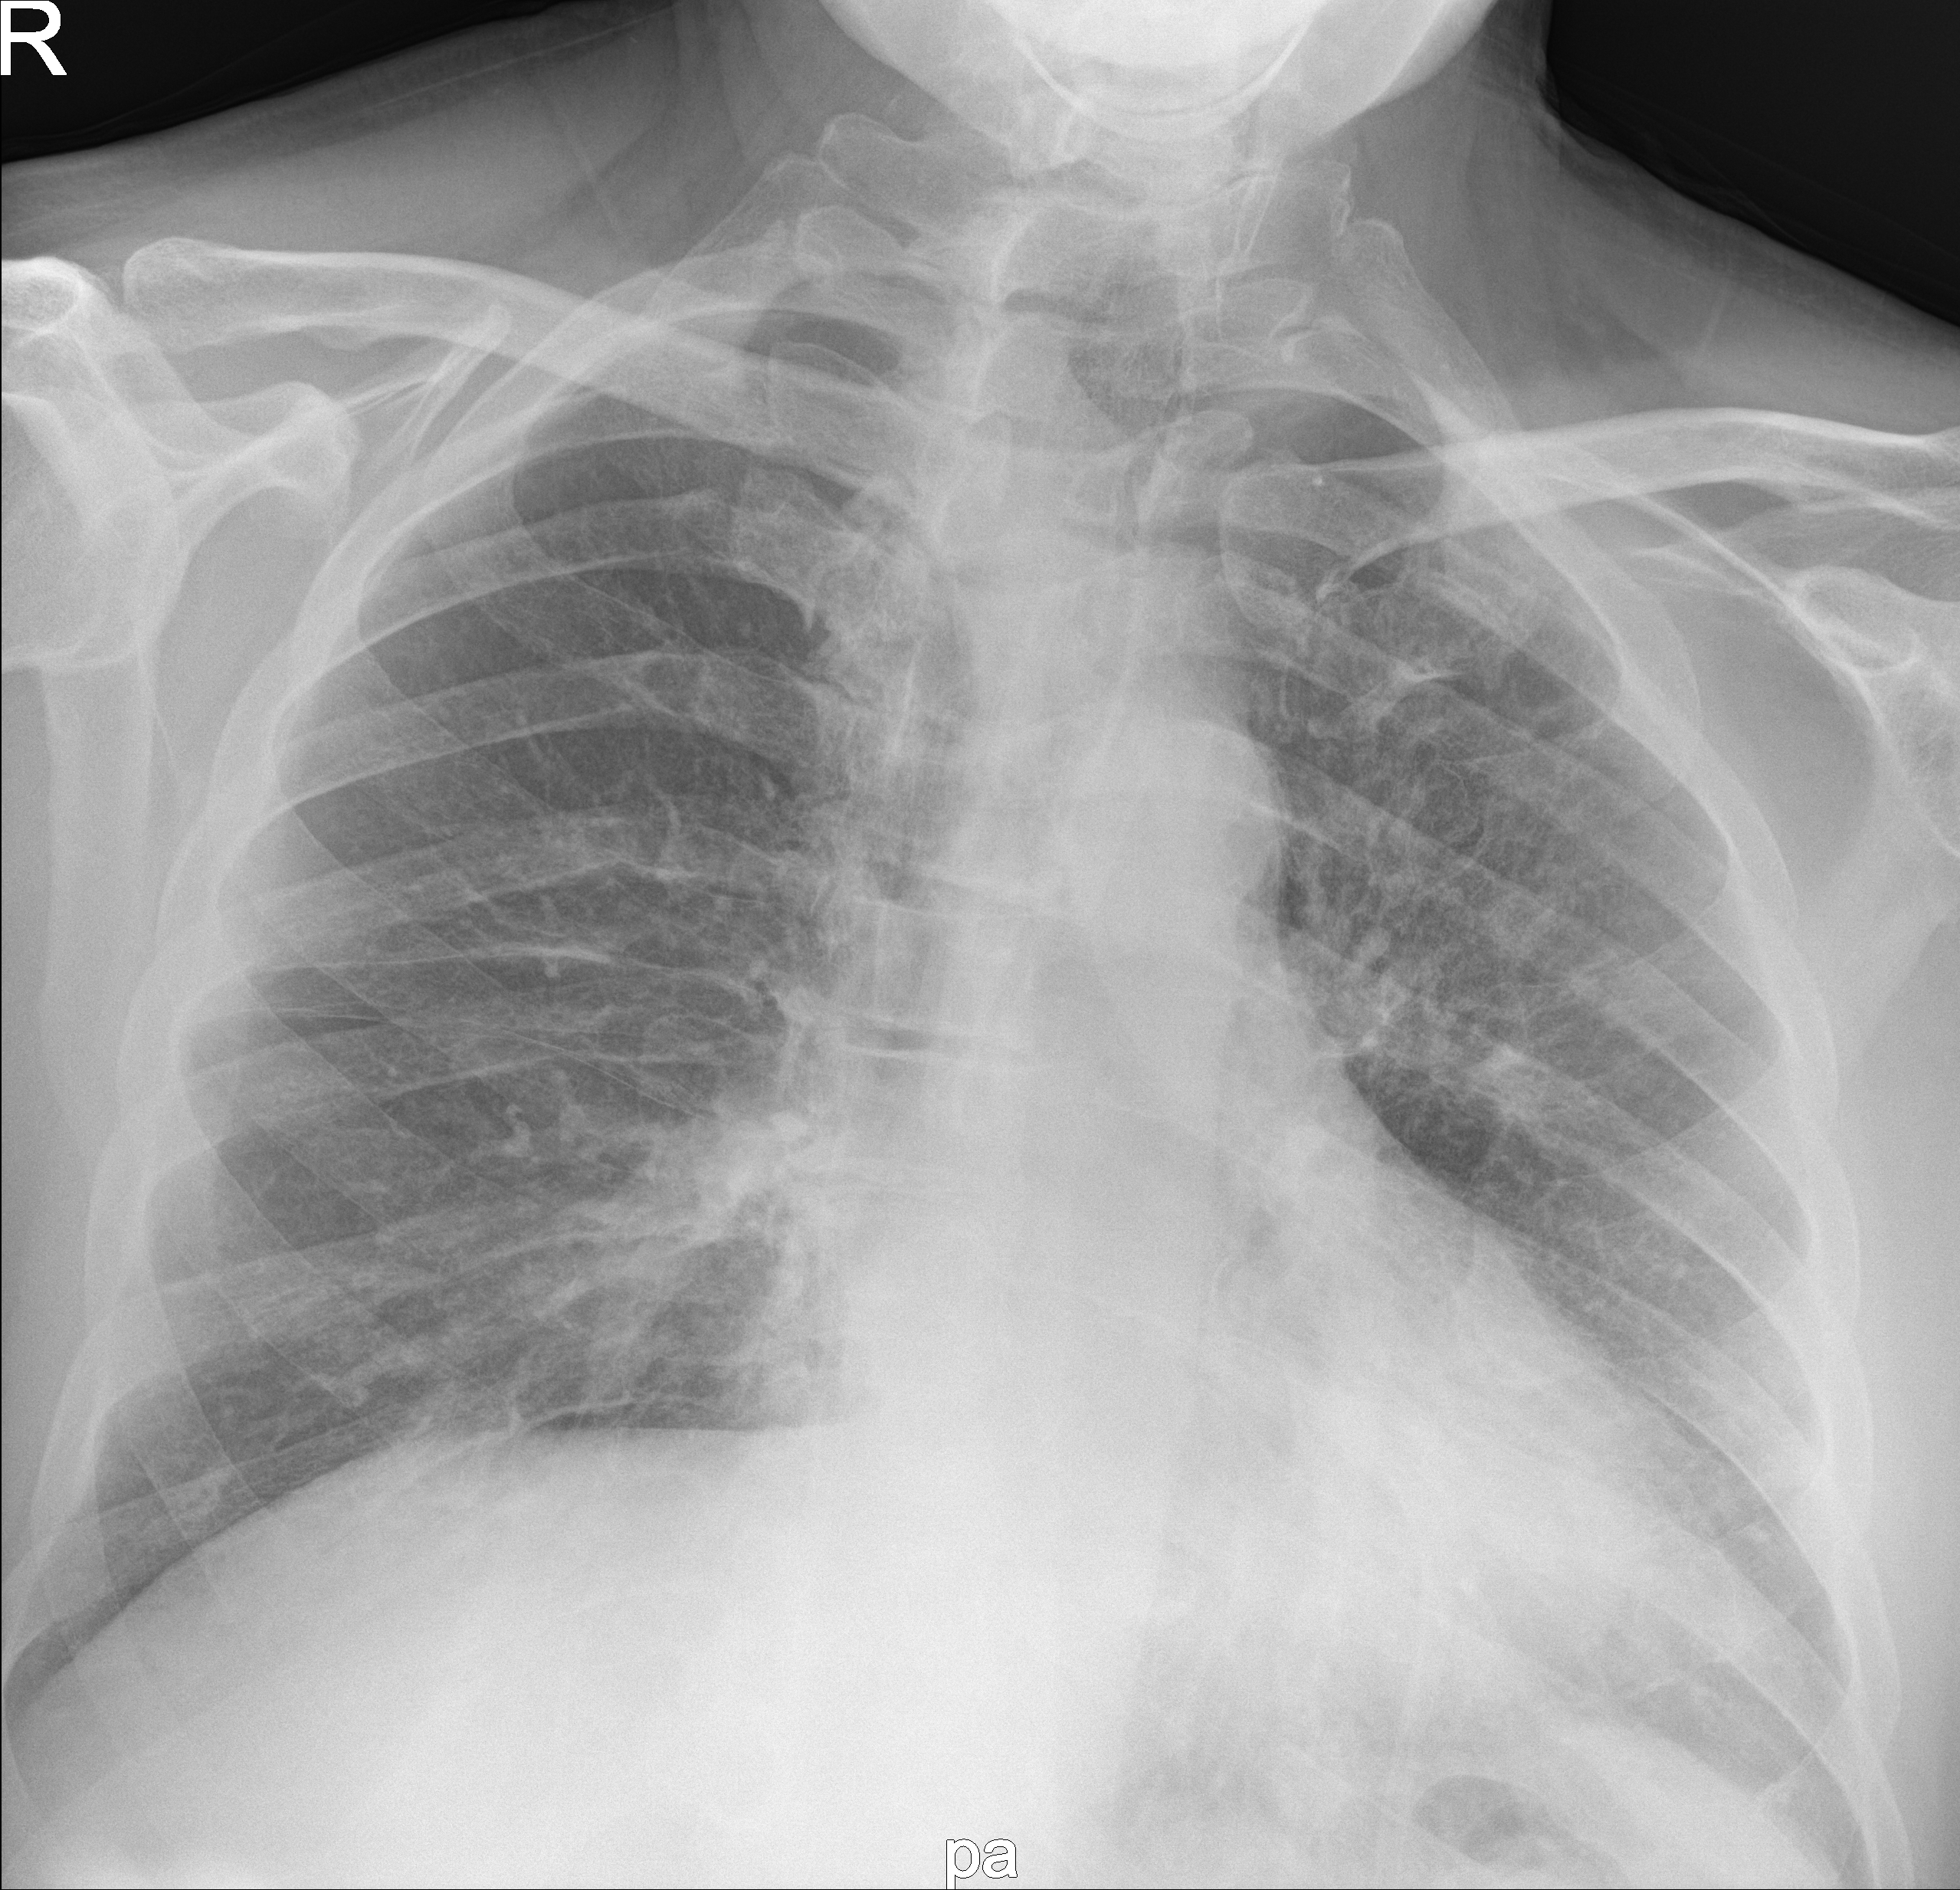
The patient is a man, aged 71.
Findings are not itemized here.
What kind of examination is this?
Chest X-ray, PA (posteroanterior) projection.
The patient's COVID-19 swab test came back positive.